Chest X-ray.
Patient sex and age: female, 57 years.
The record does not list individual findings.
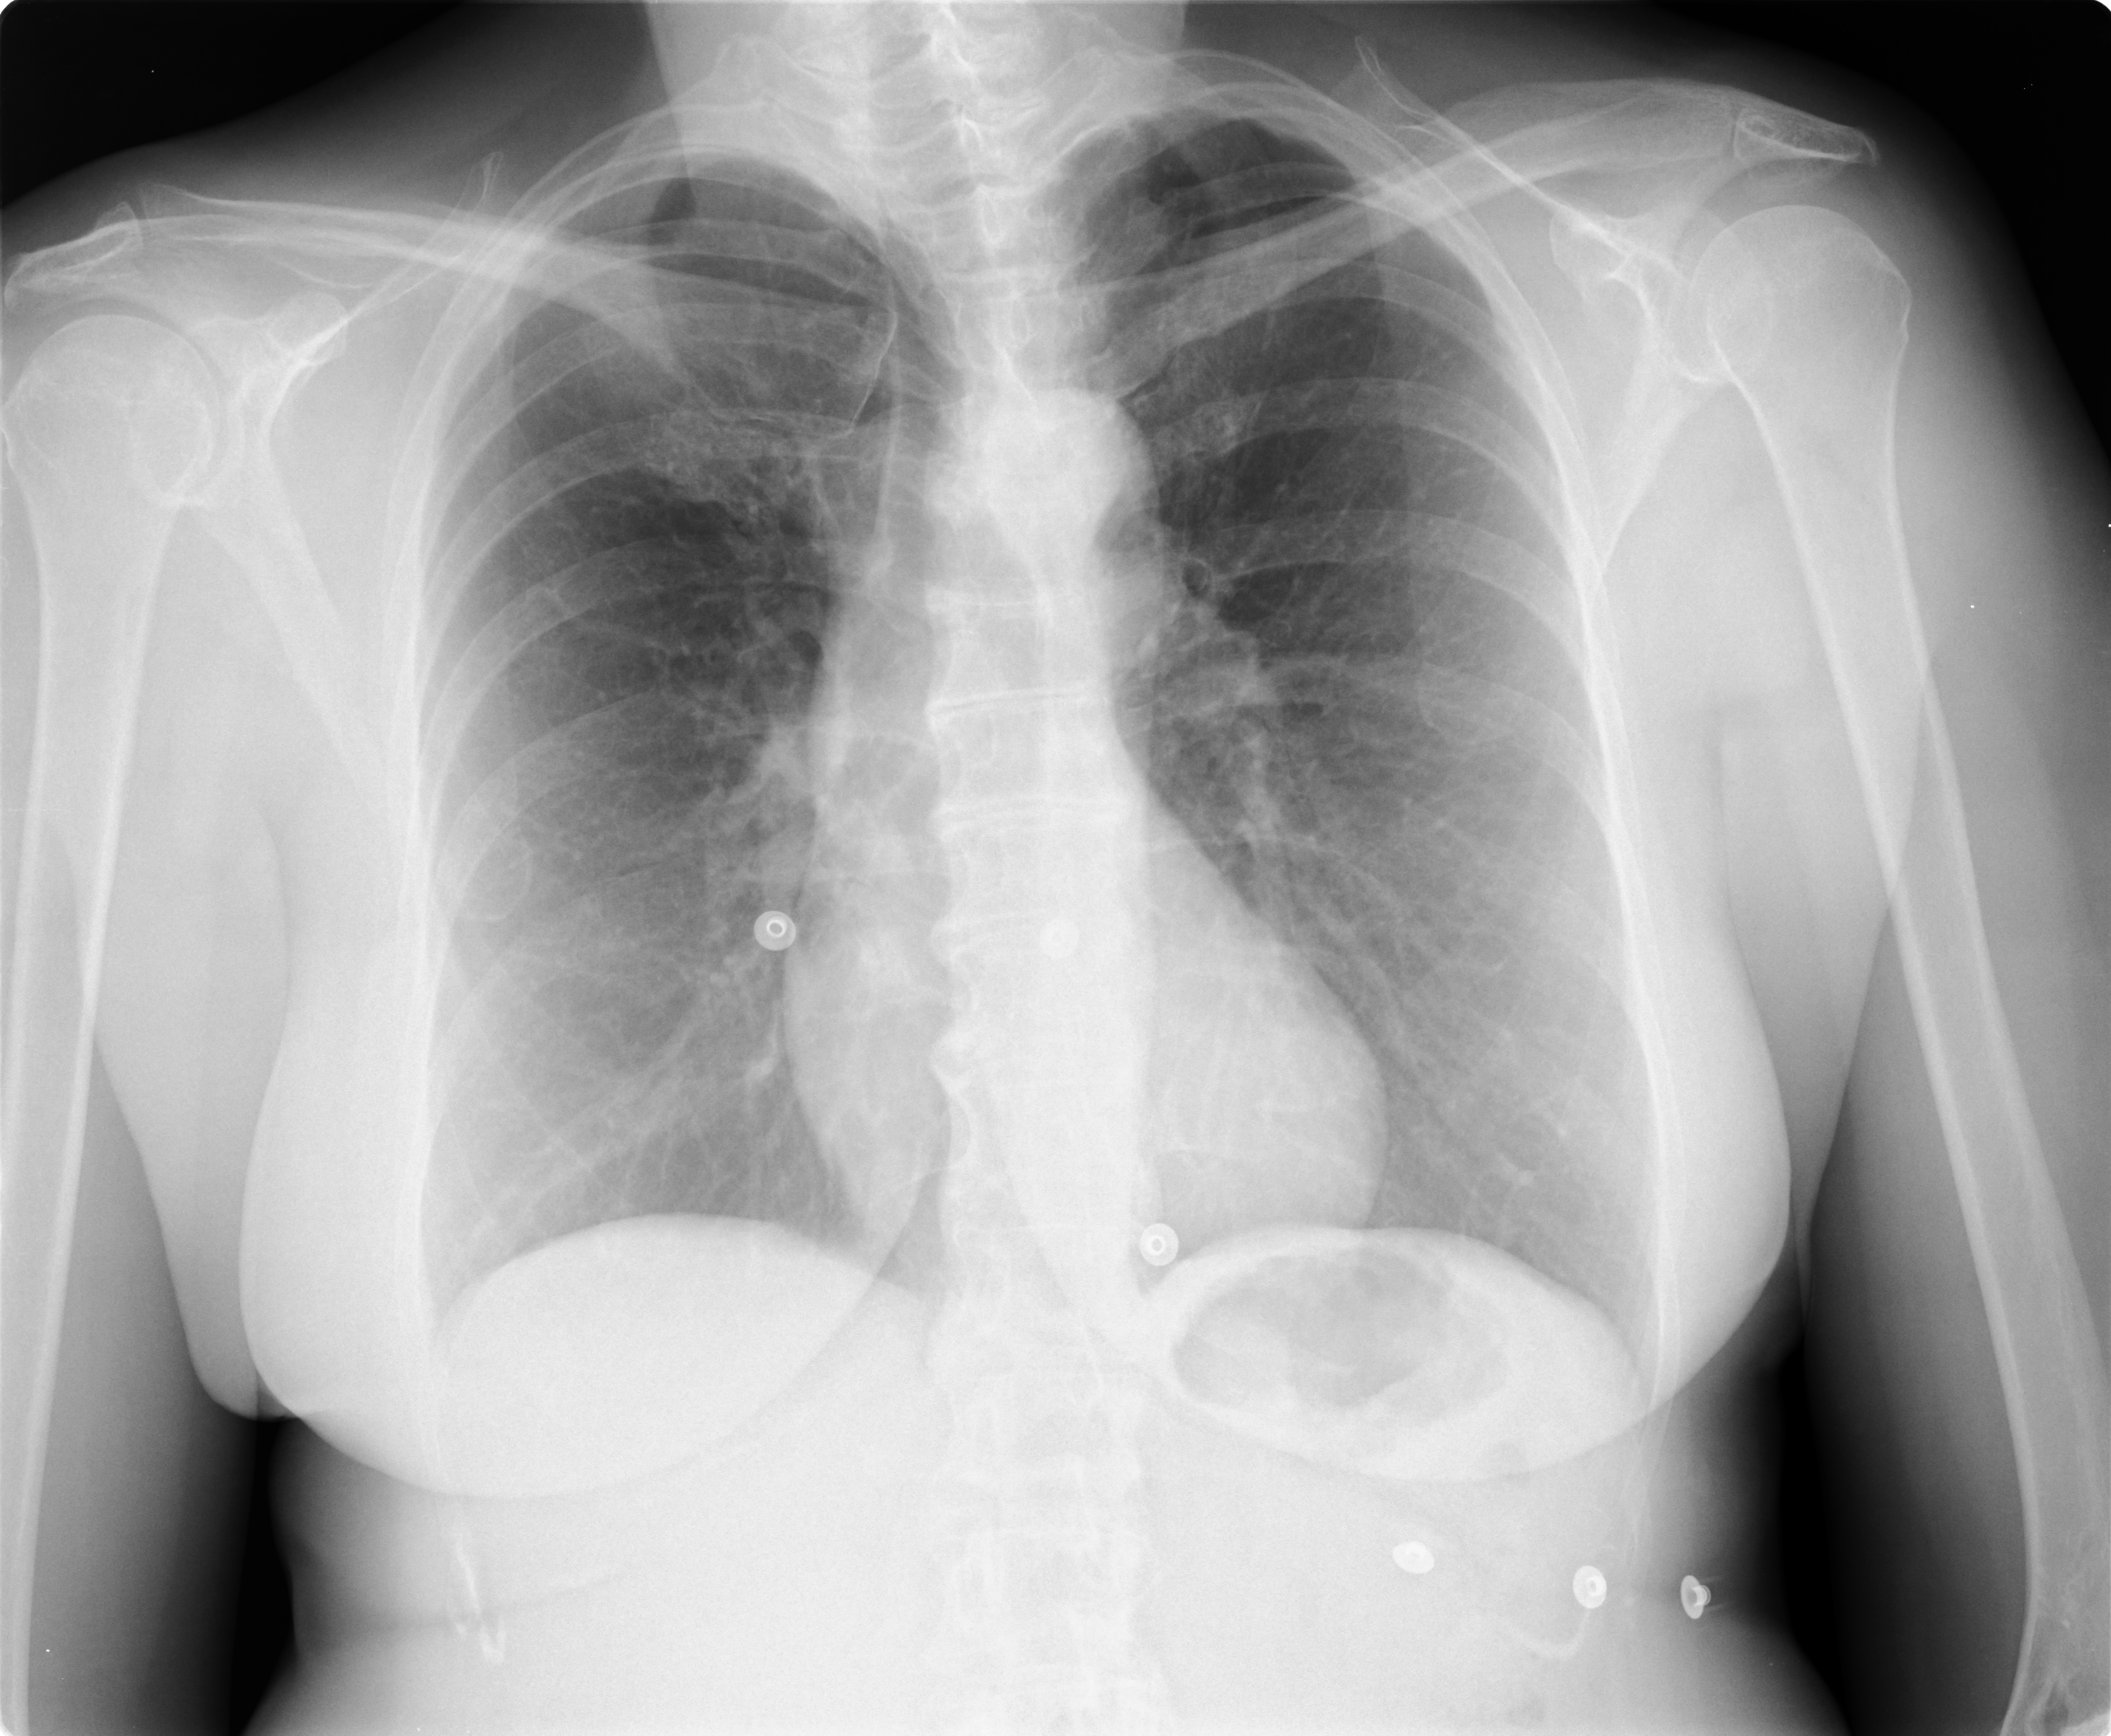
SARS-CoV-2 swab:
Positive.
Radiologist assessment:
No apparent lung finding recorded.